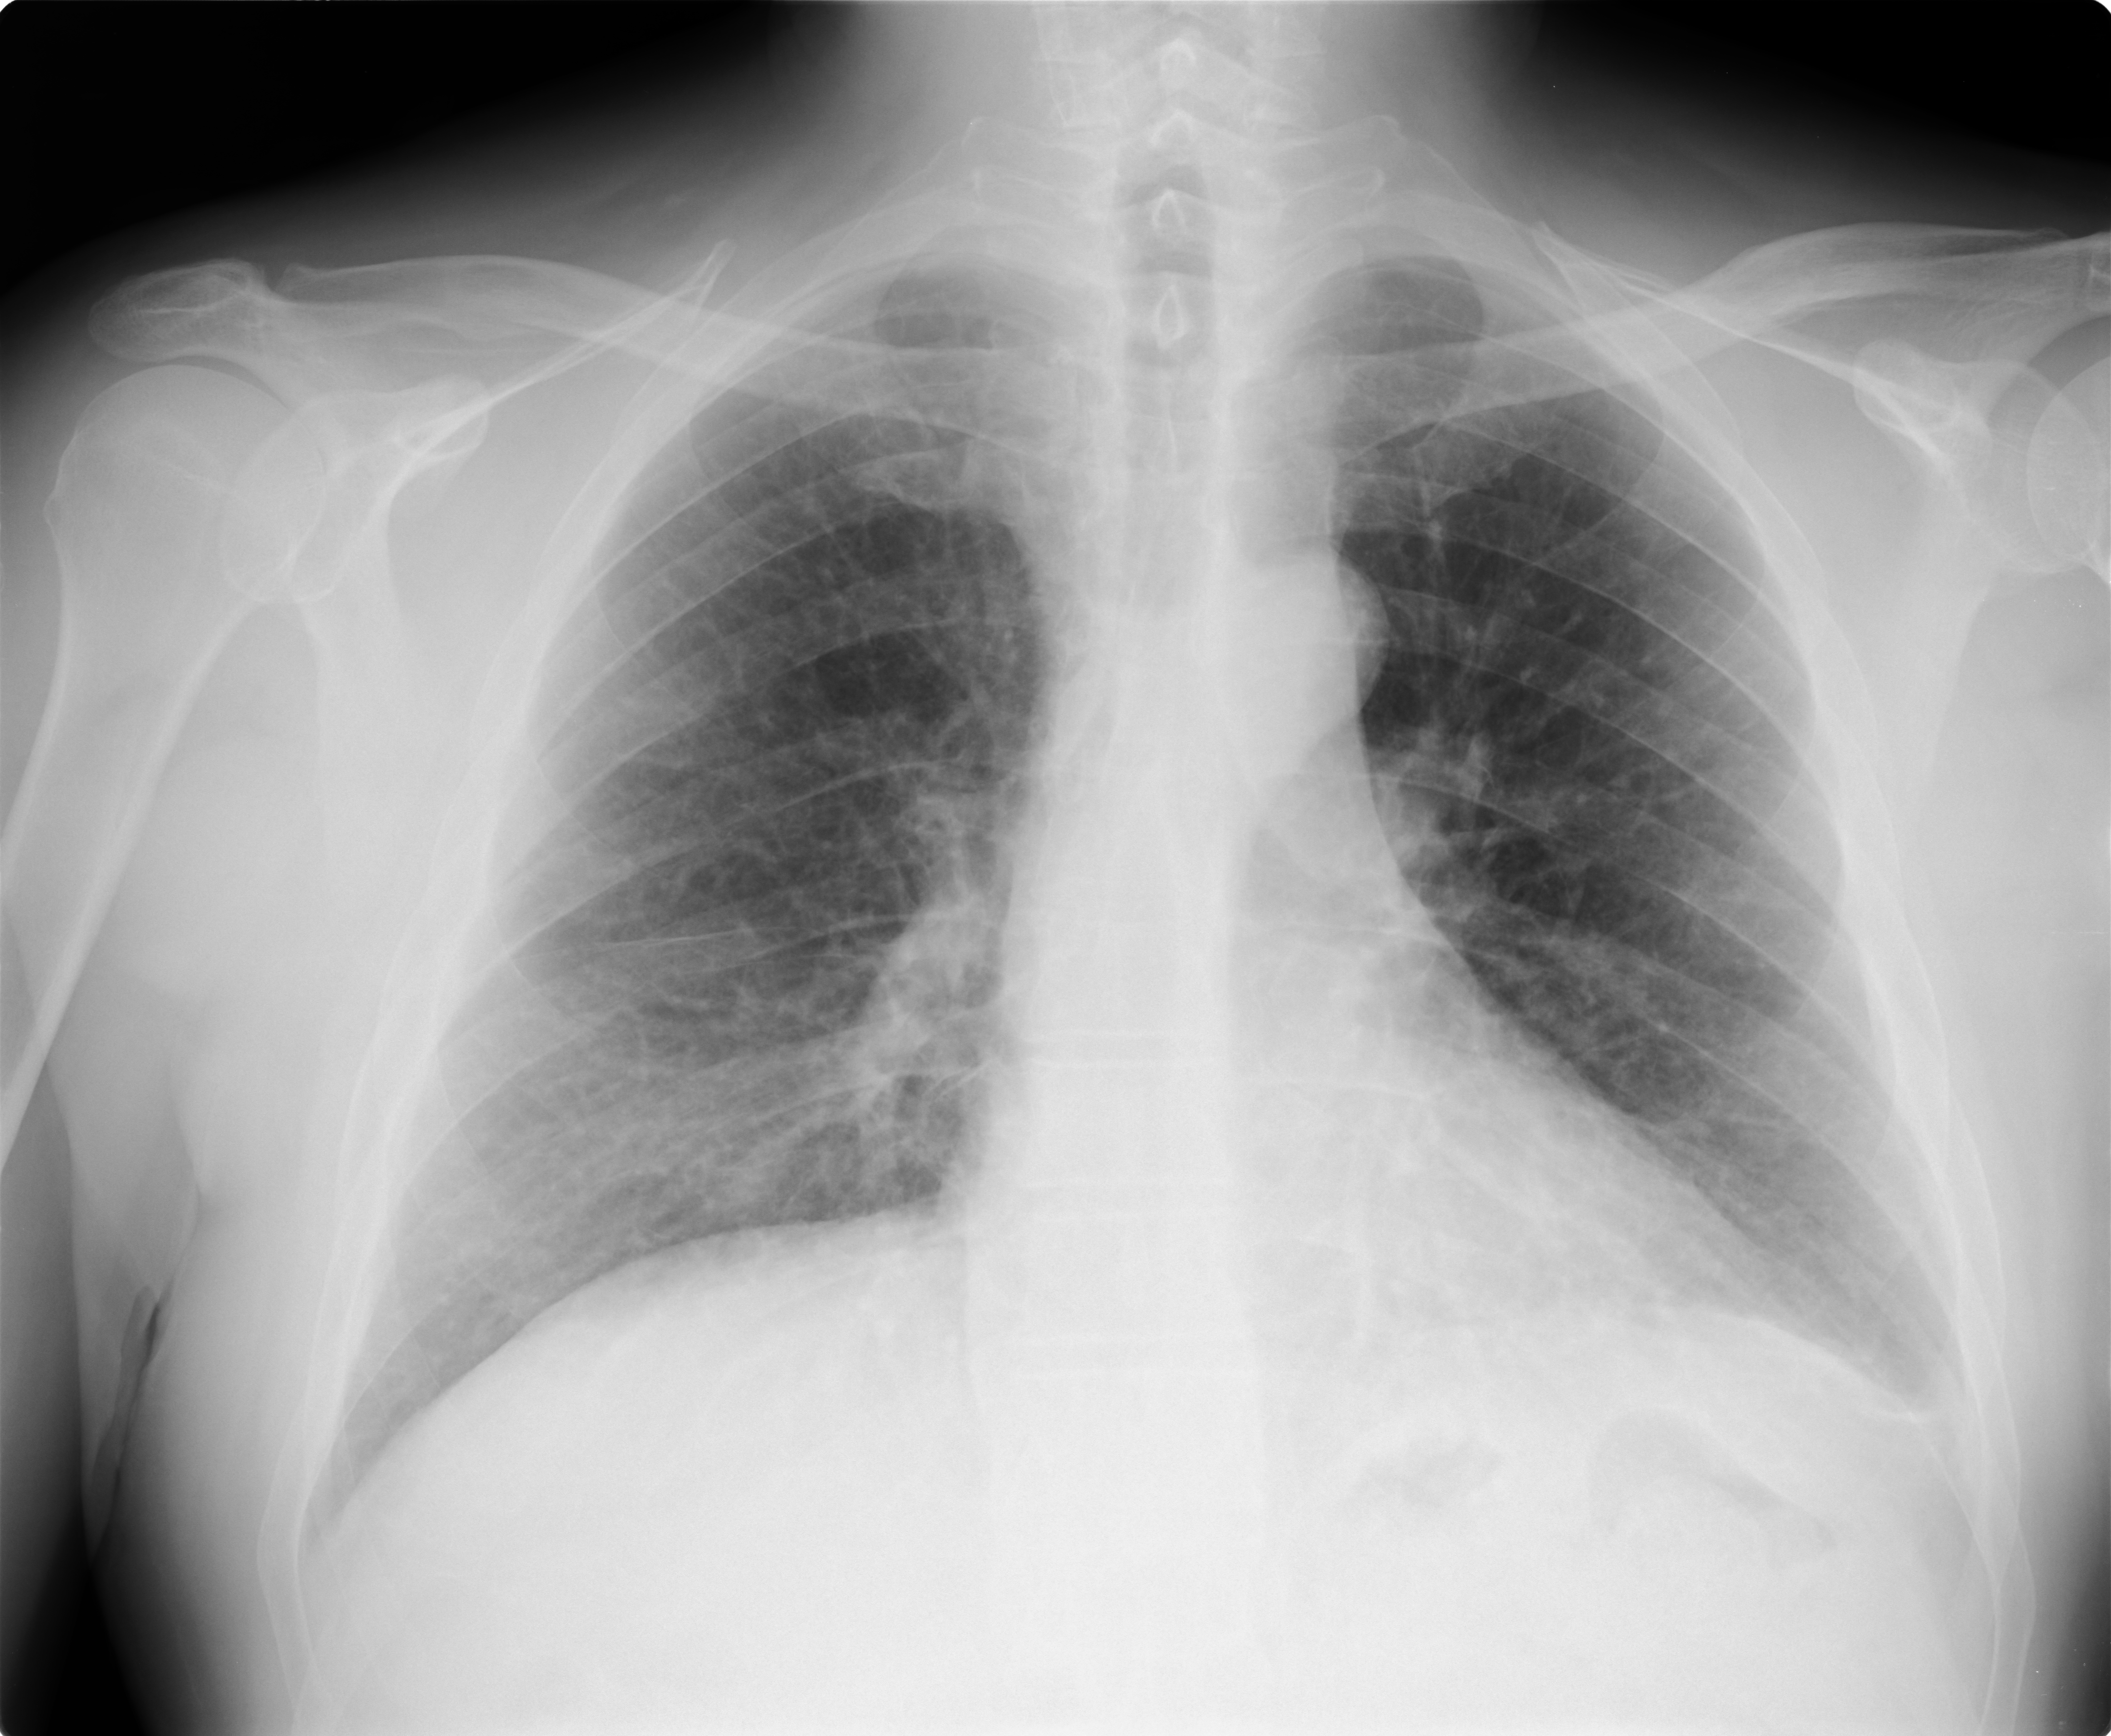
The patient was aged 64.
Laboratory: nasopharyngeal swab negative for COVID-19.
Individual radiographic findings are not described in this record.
{"exam": "chest X-ray", "sex": "male", "radiologist_review": "abnormal finding present"}